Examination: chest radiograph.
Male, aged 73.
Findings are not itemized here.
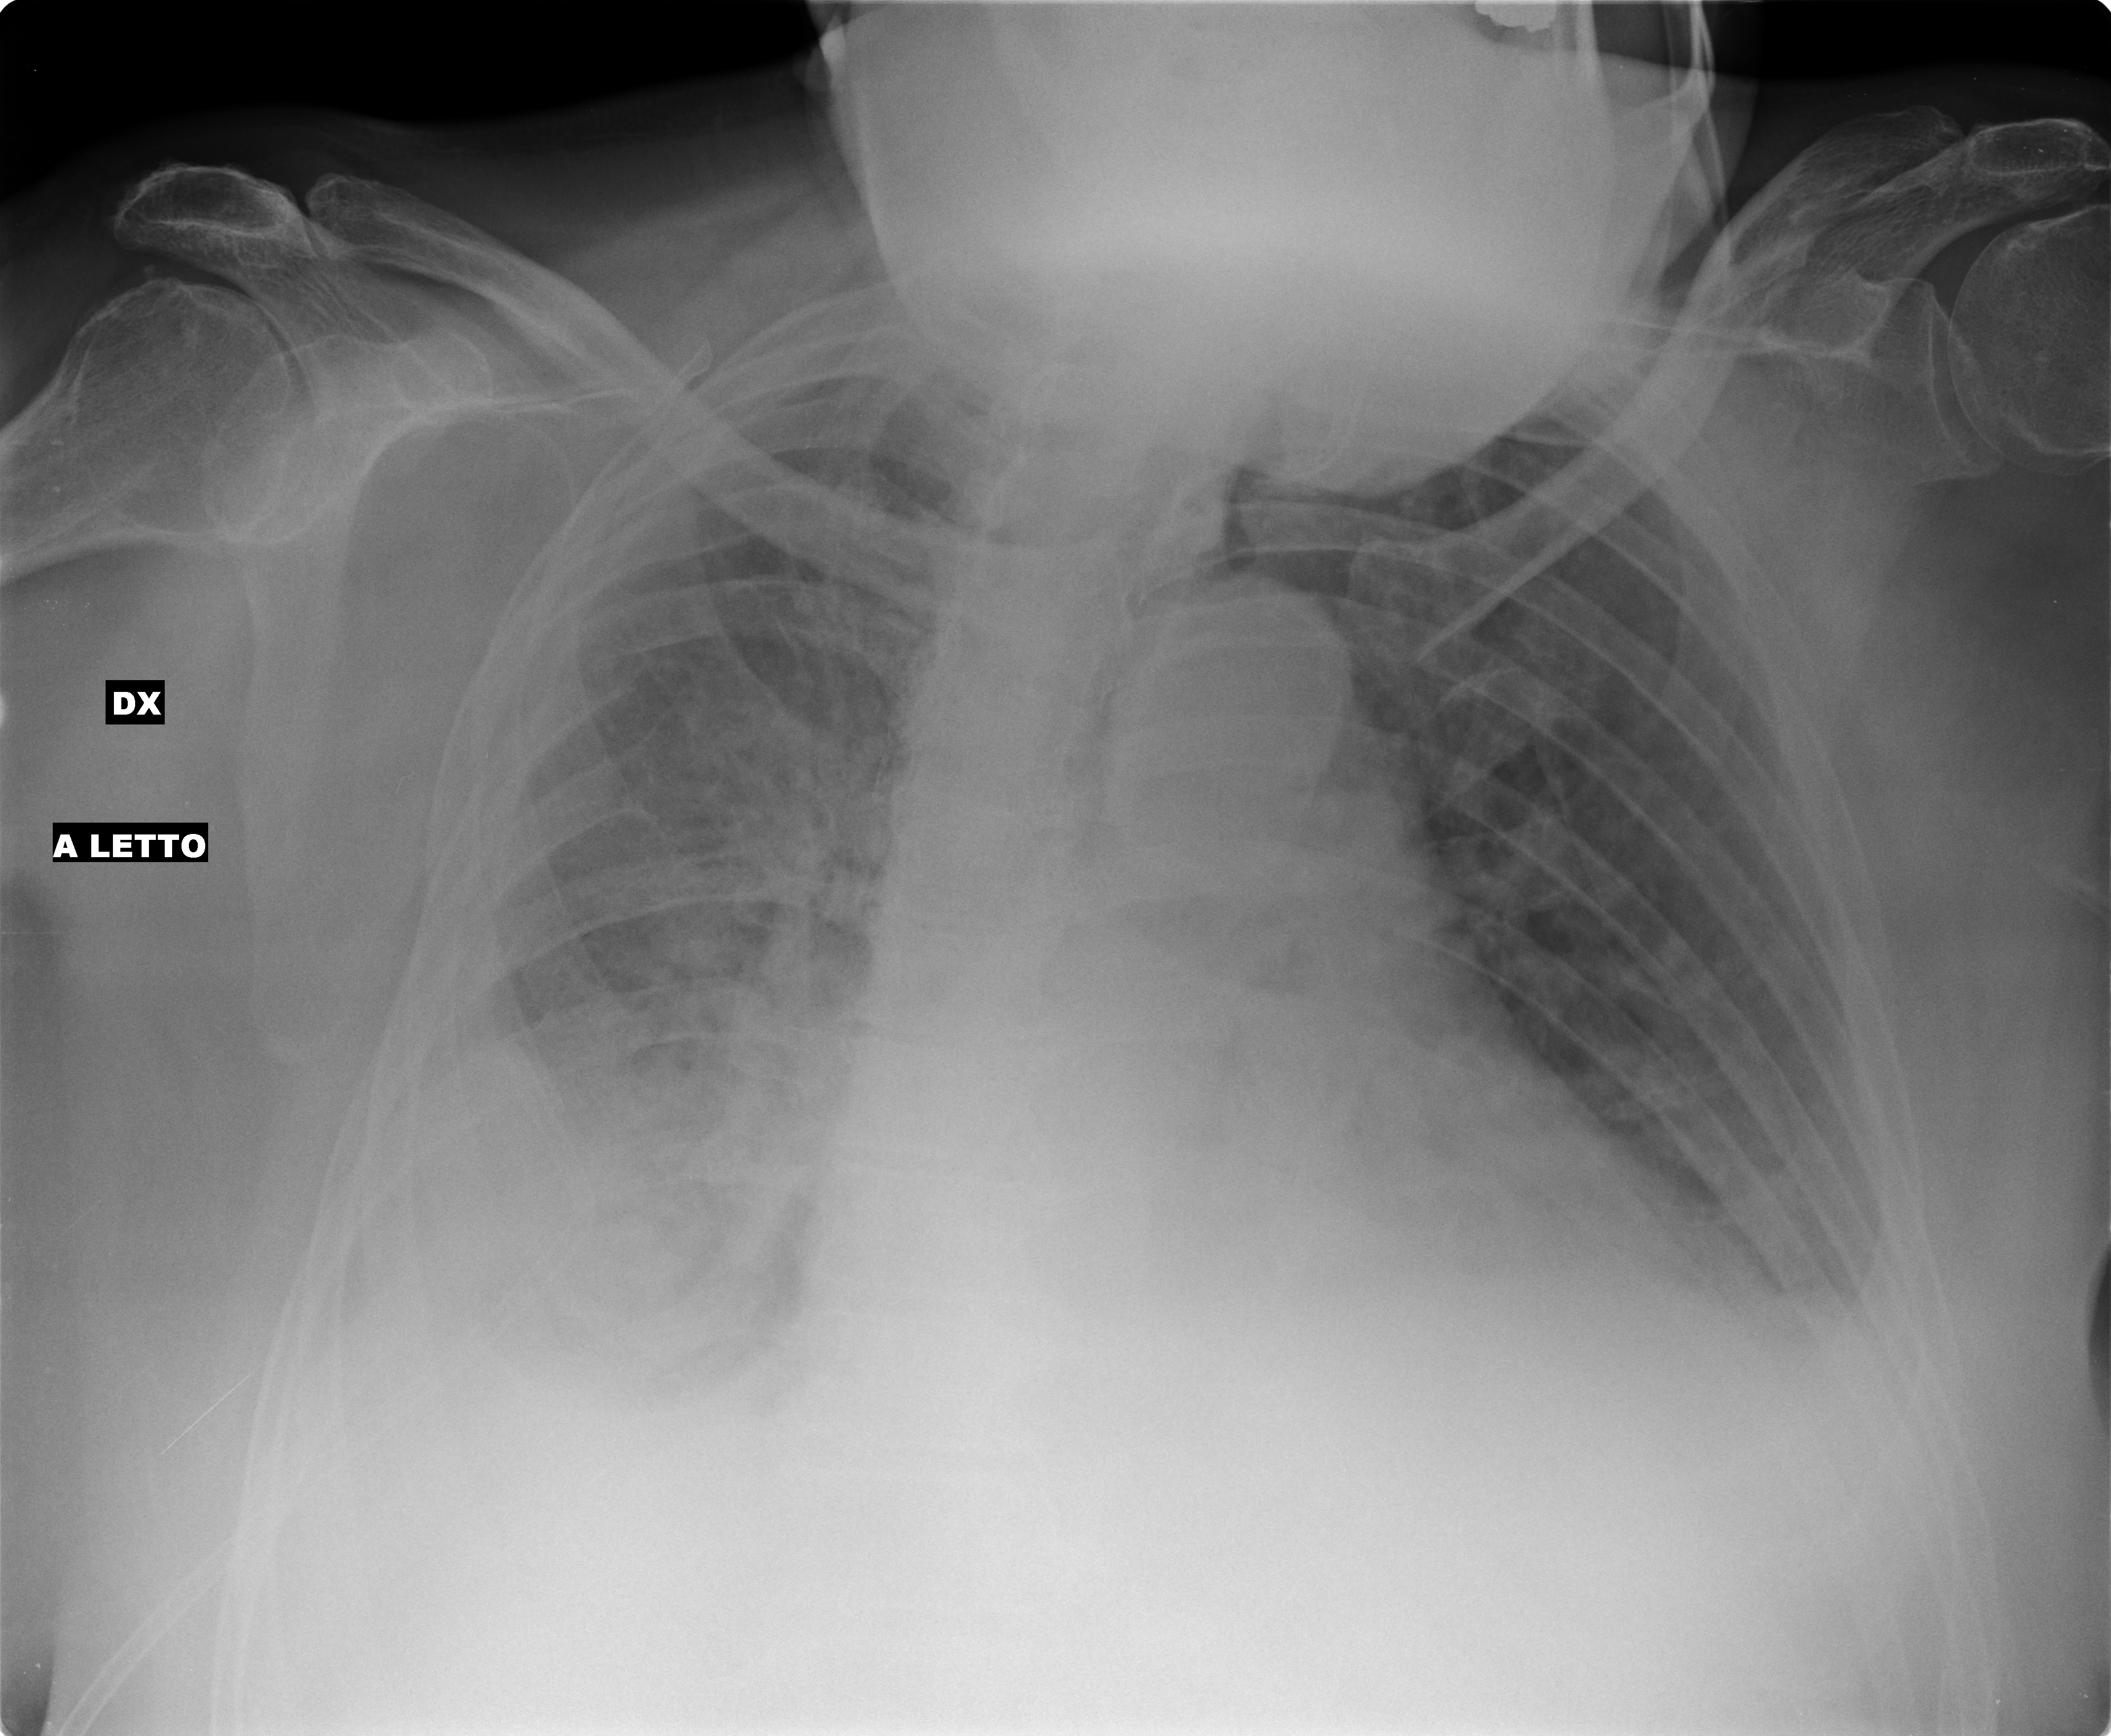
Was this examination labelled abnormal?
Yes. Radiologists classed the examination as showing a radiological finding.
A nasopharyngeal swab did not detect SARS-CoV-2 in this patient.